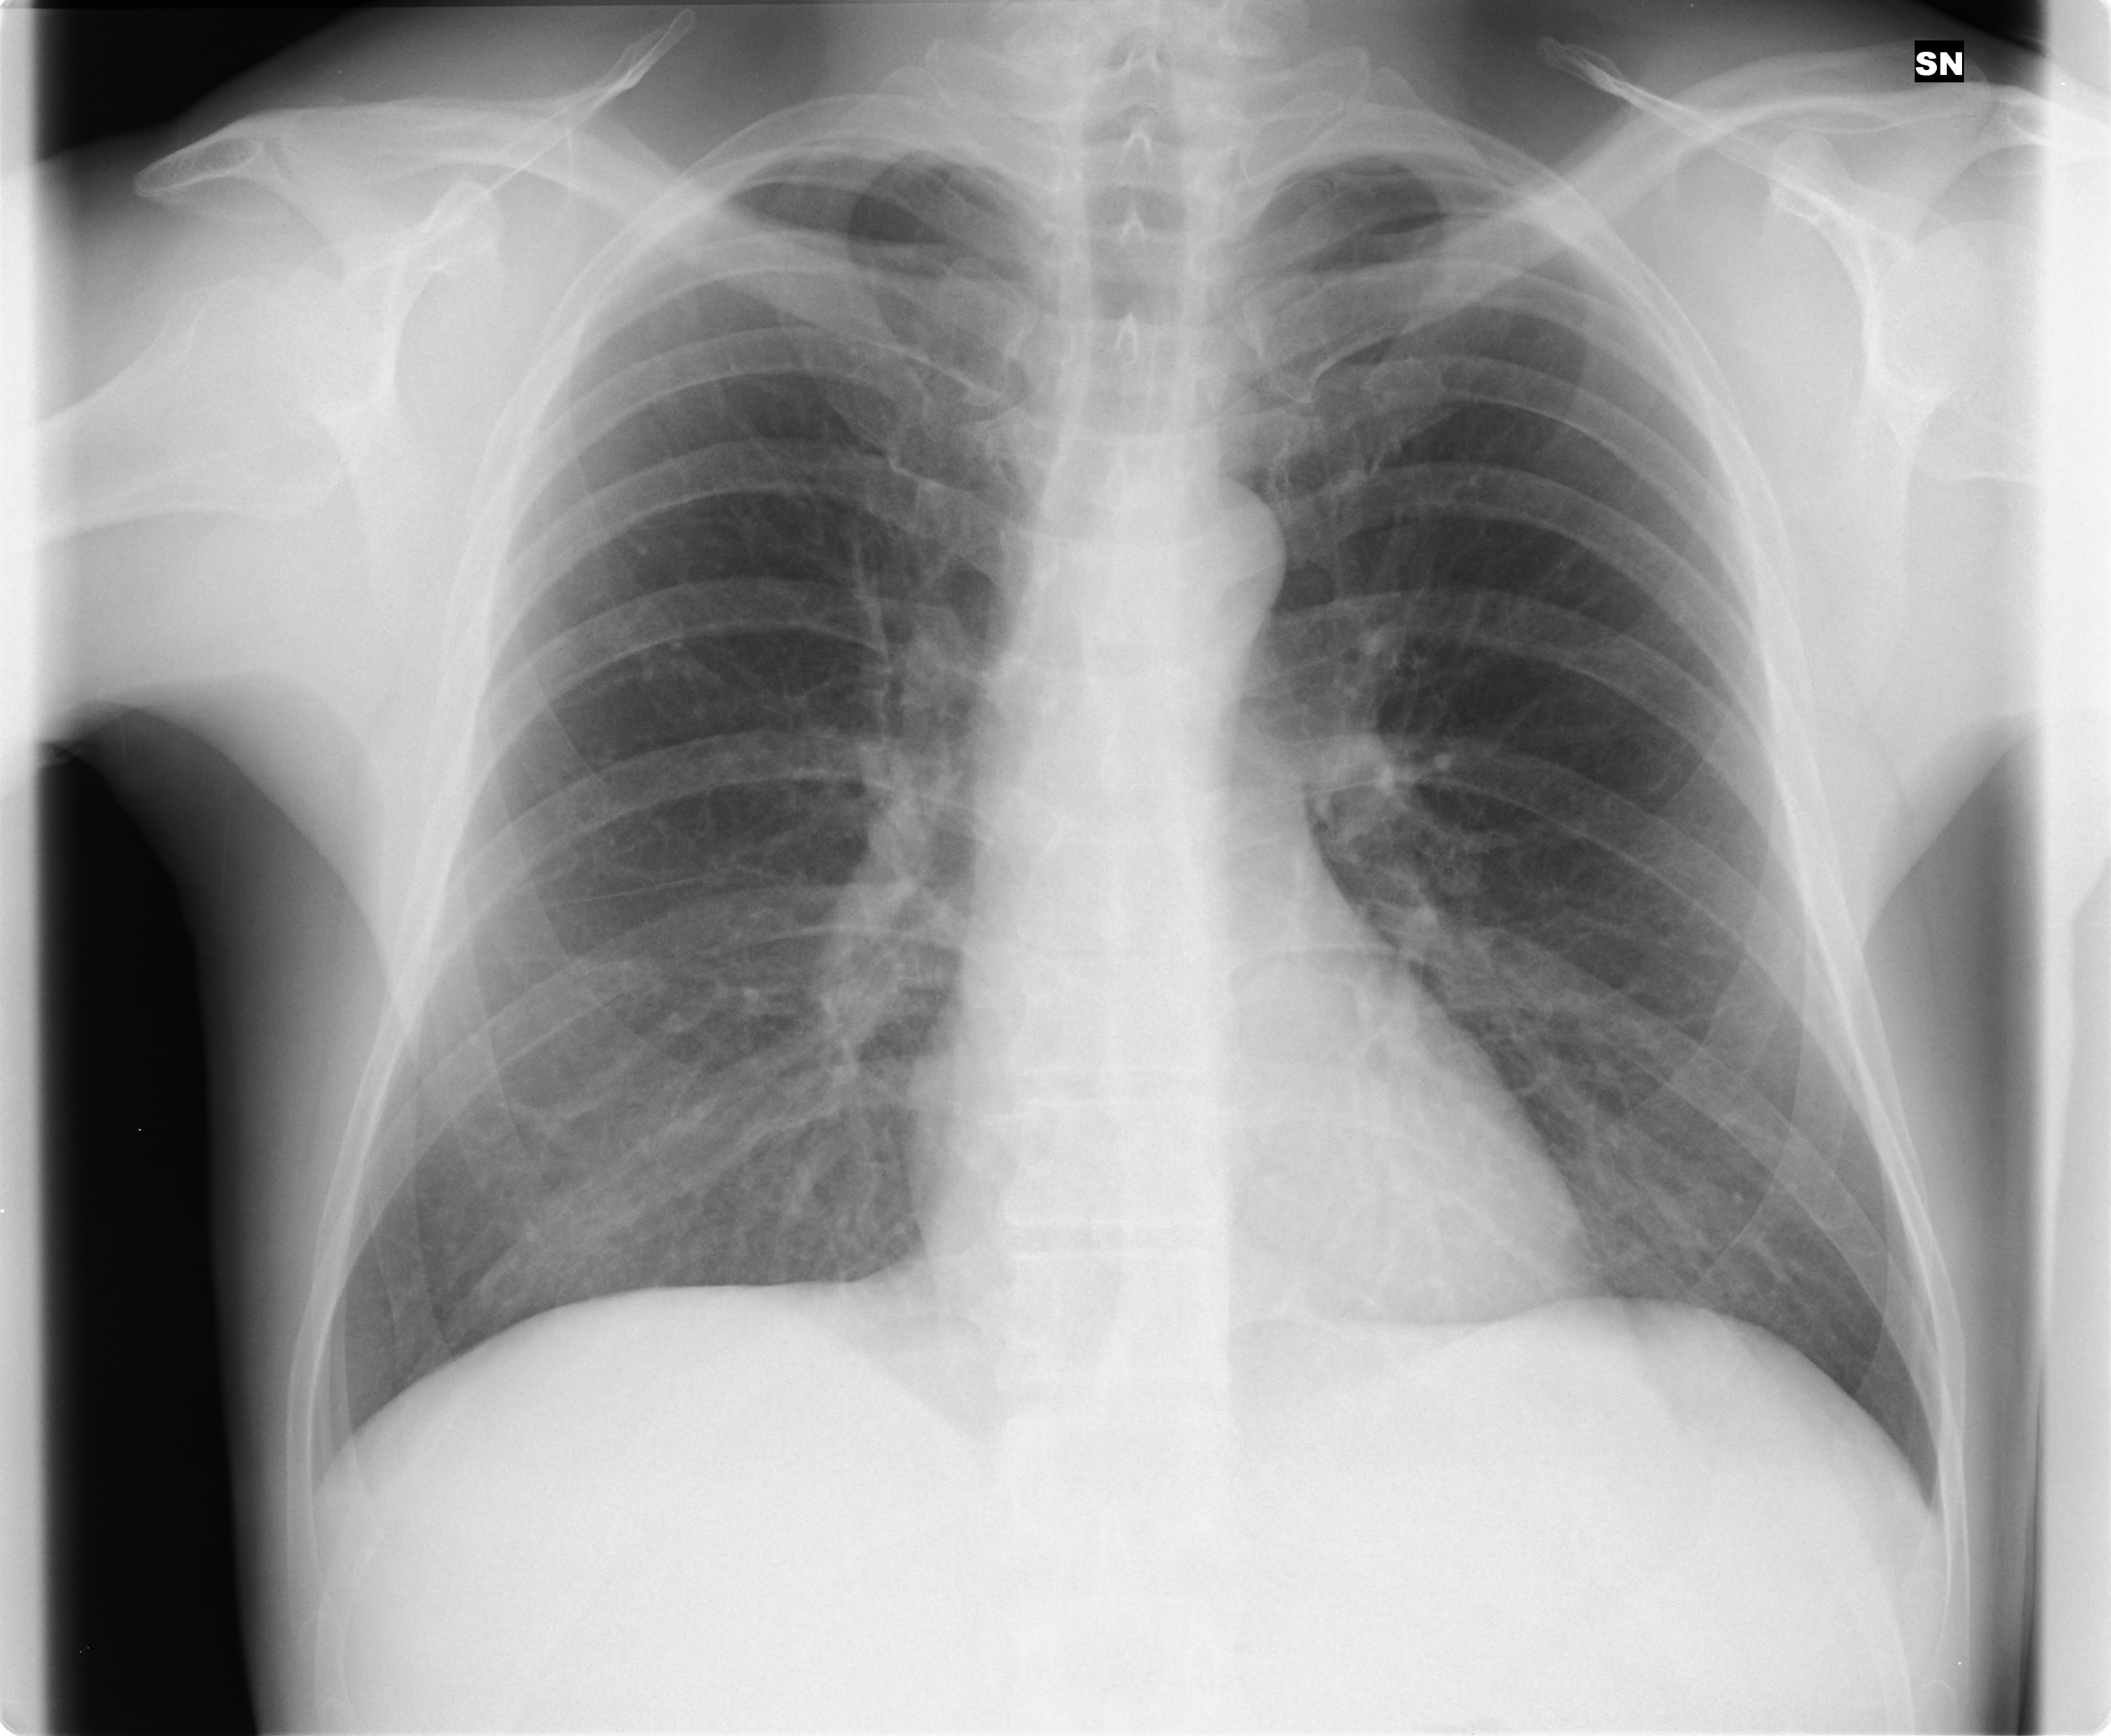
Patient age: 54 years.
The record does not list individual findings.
{
  "study": "chest radiograph",
  "patient_sex": "male",
  "sars_cov_2_swab": "negative (virus not detected)",
  "radiologist_label": "no apparent lung pathology"
}